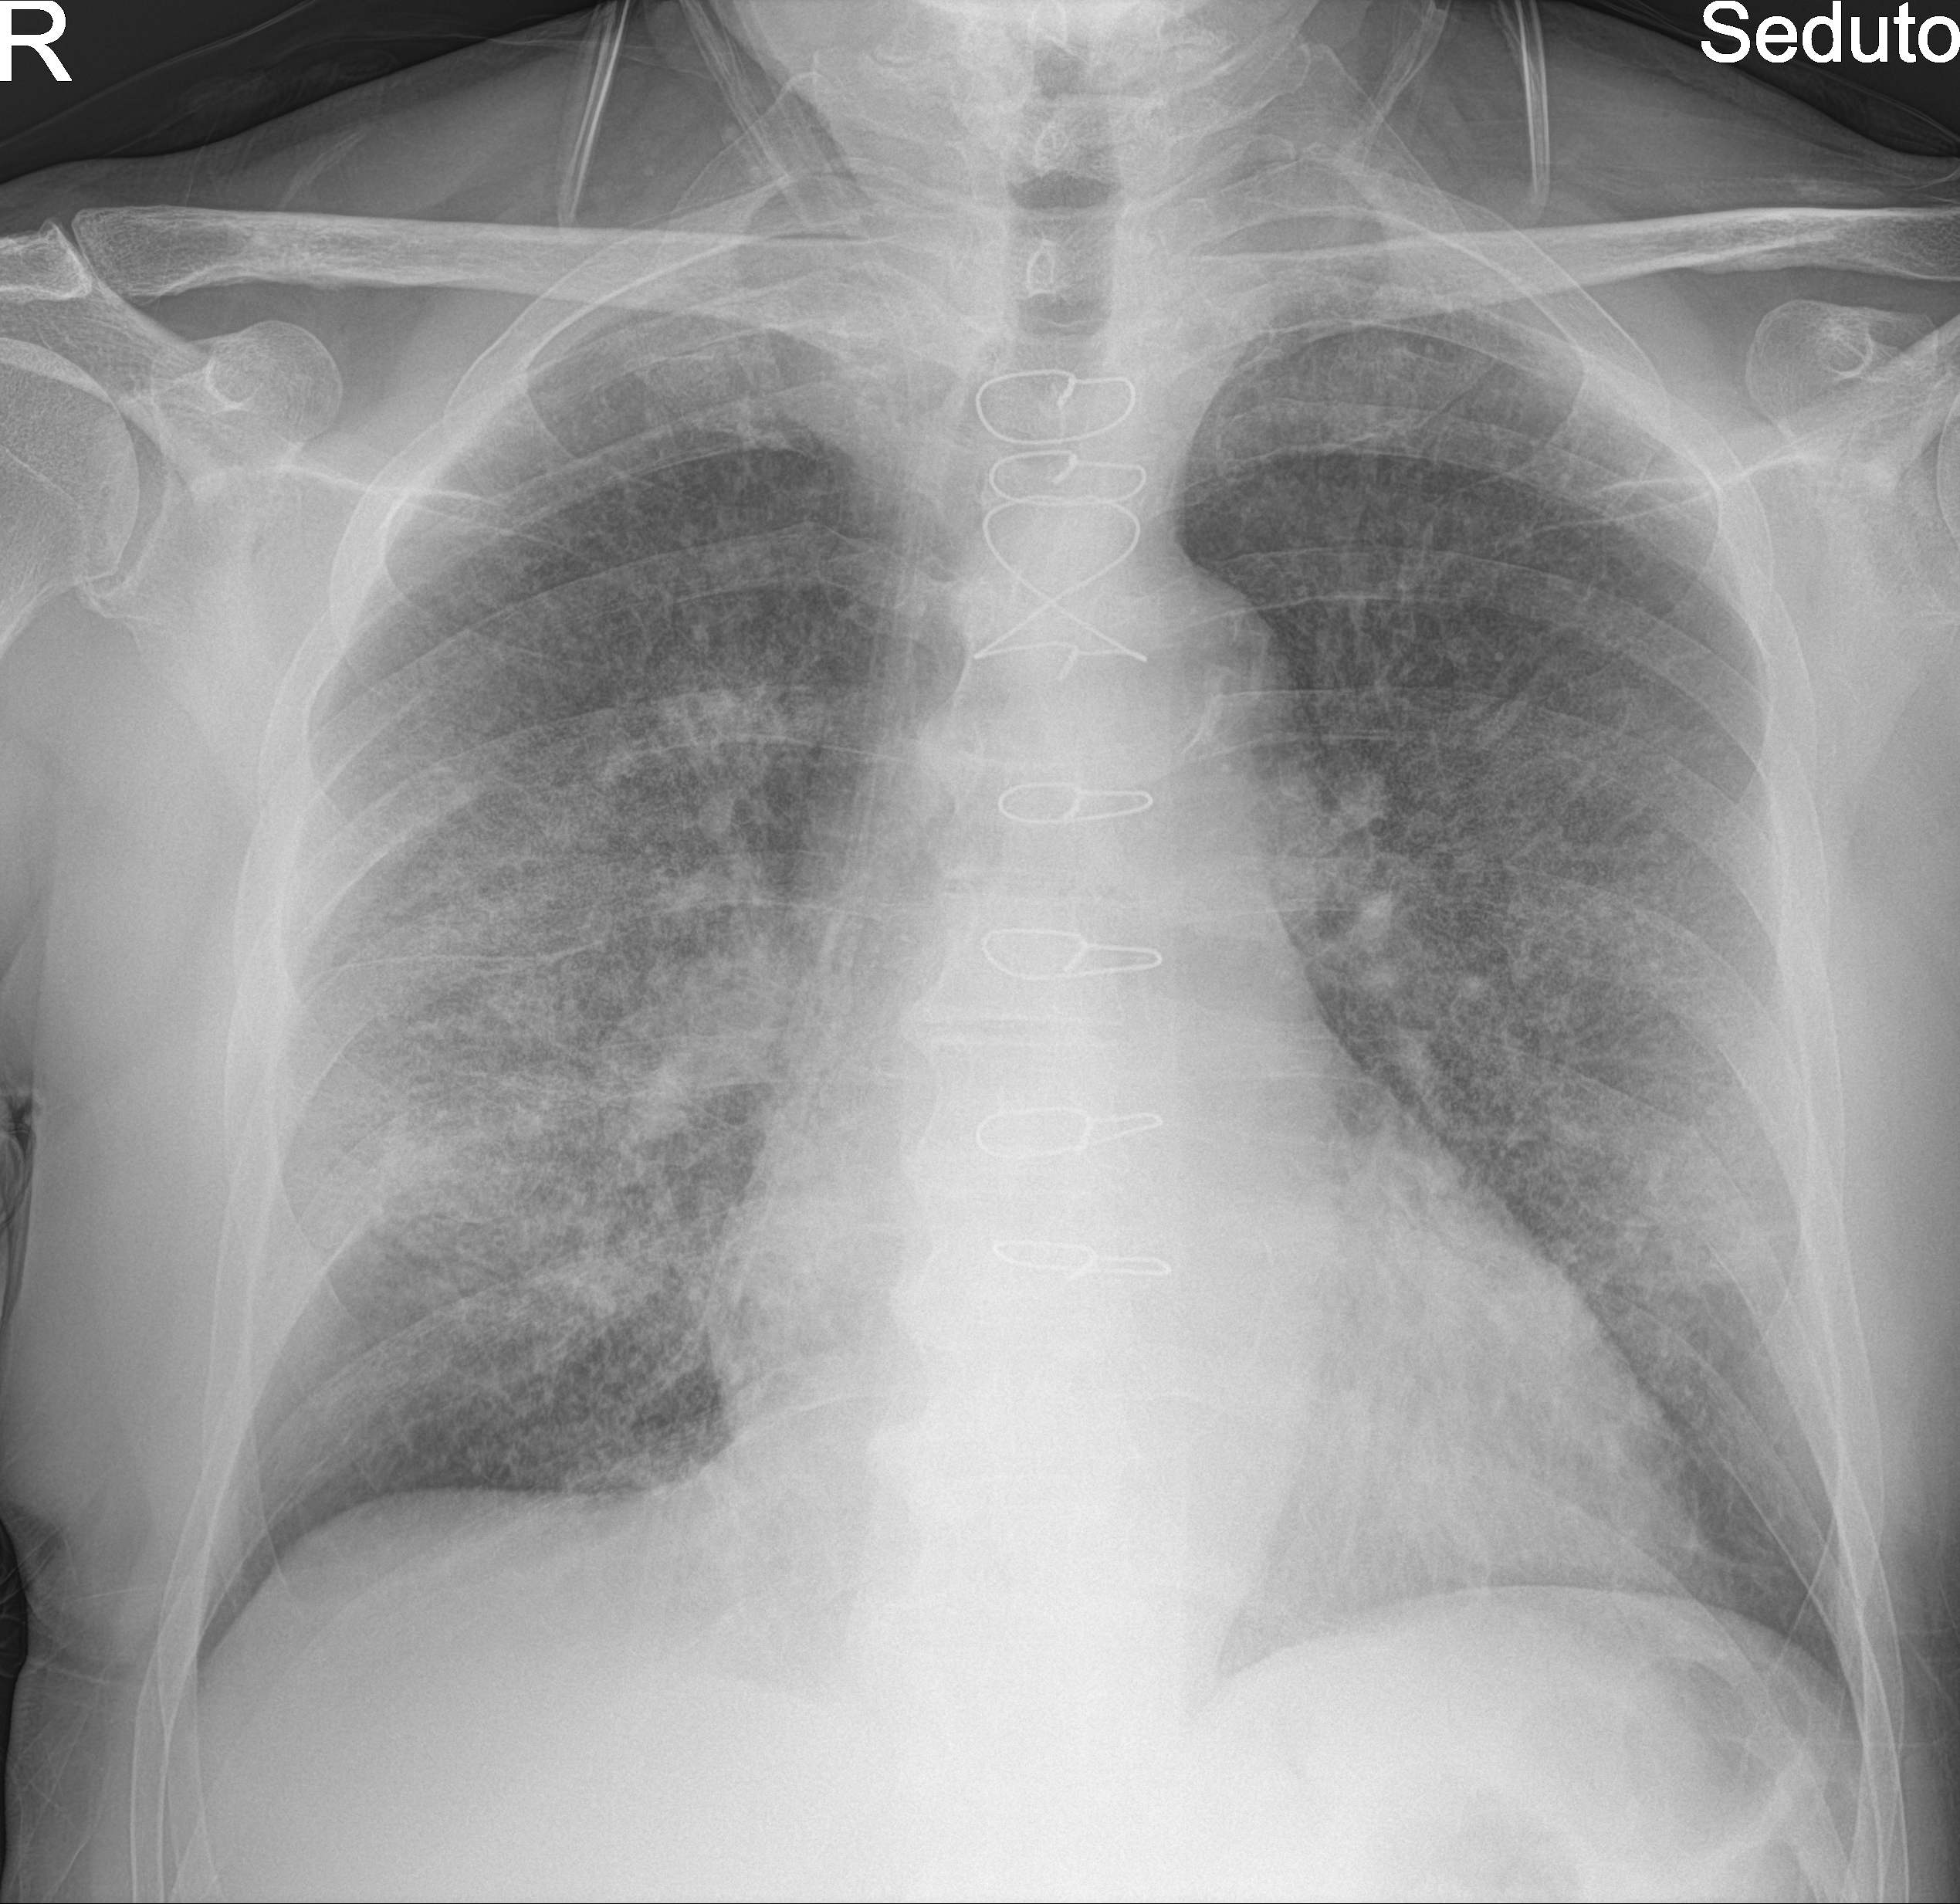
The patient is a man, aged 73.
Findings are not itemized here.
Radiograph of the thorax, AP (anteroposterior) projection.
The patient's COVID-19 swab test came back negative.